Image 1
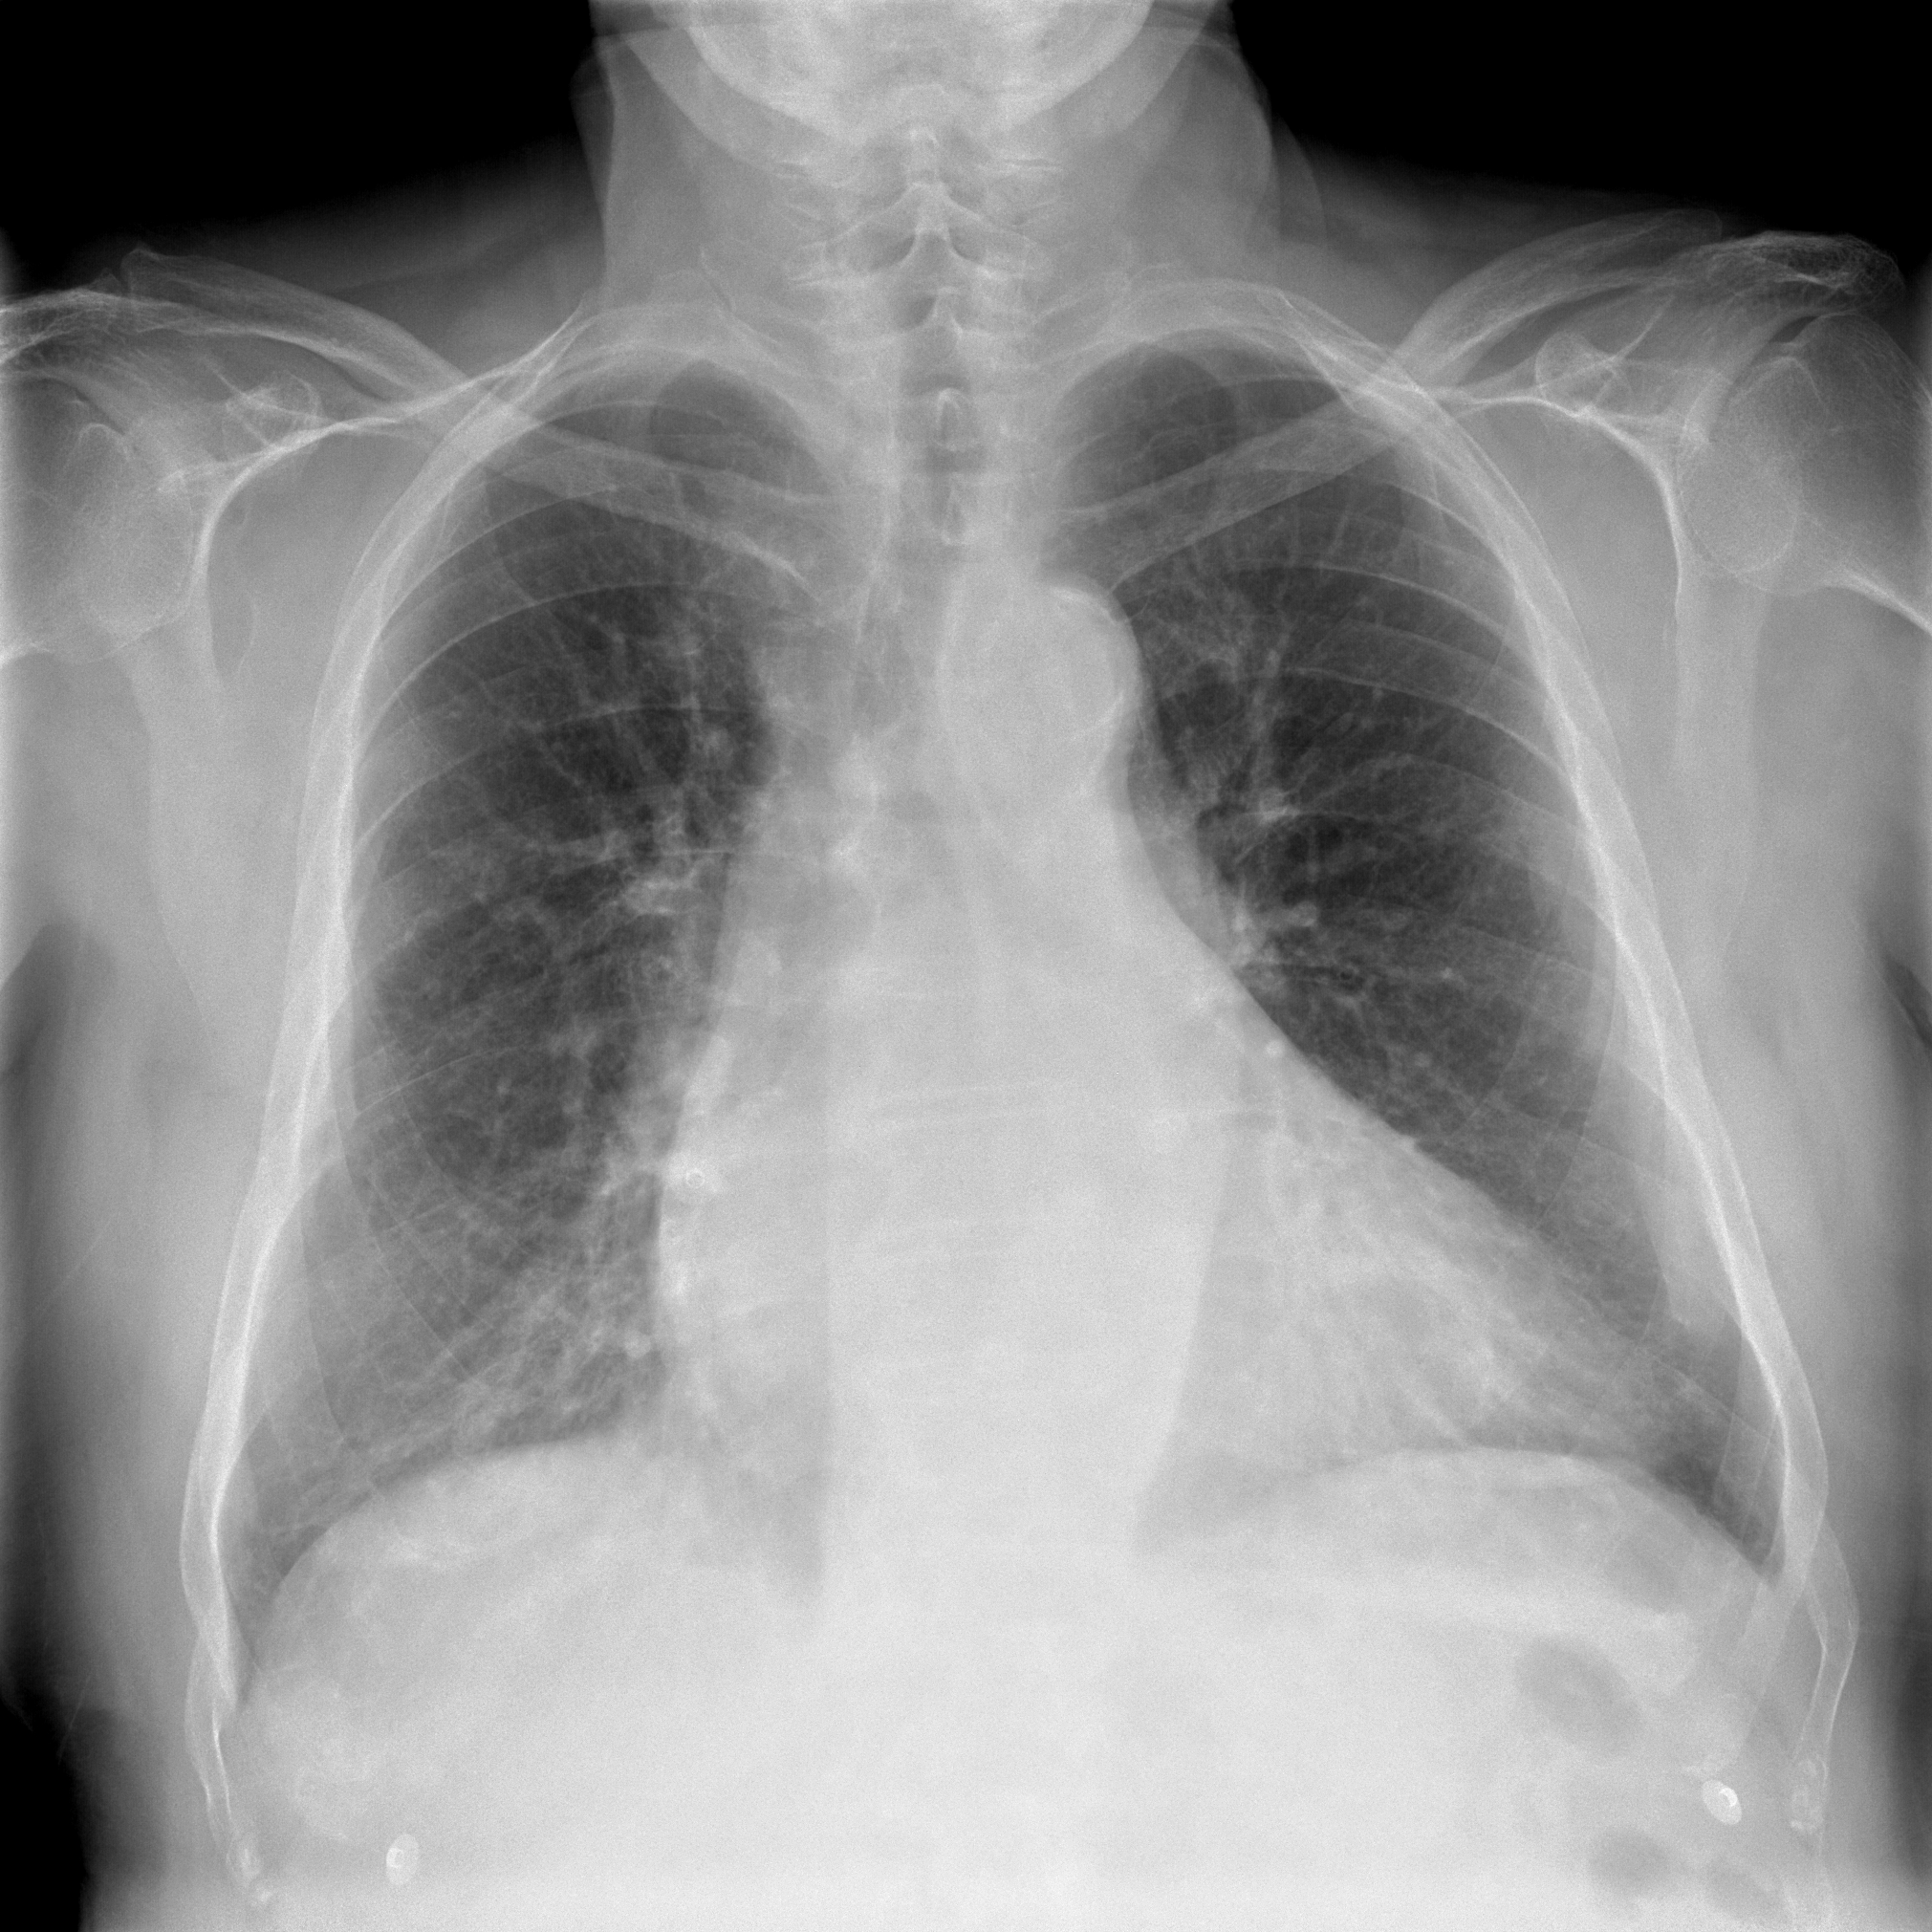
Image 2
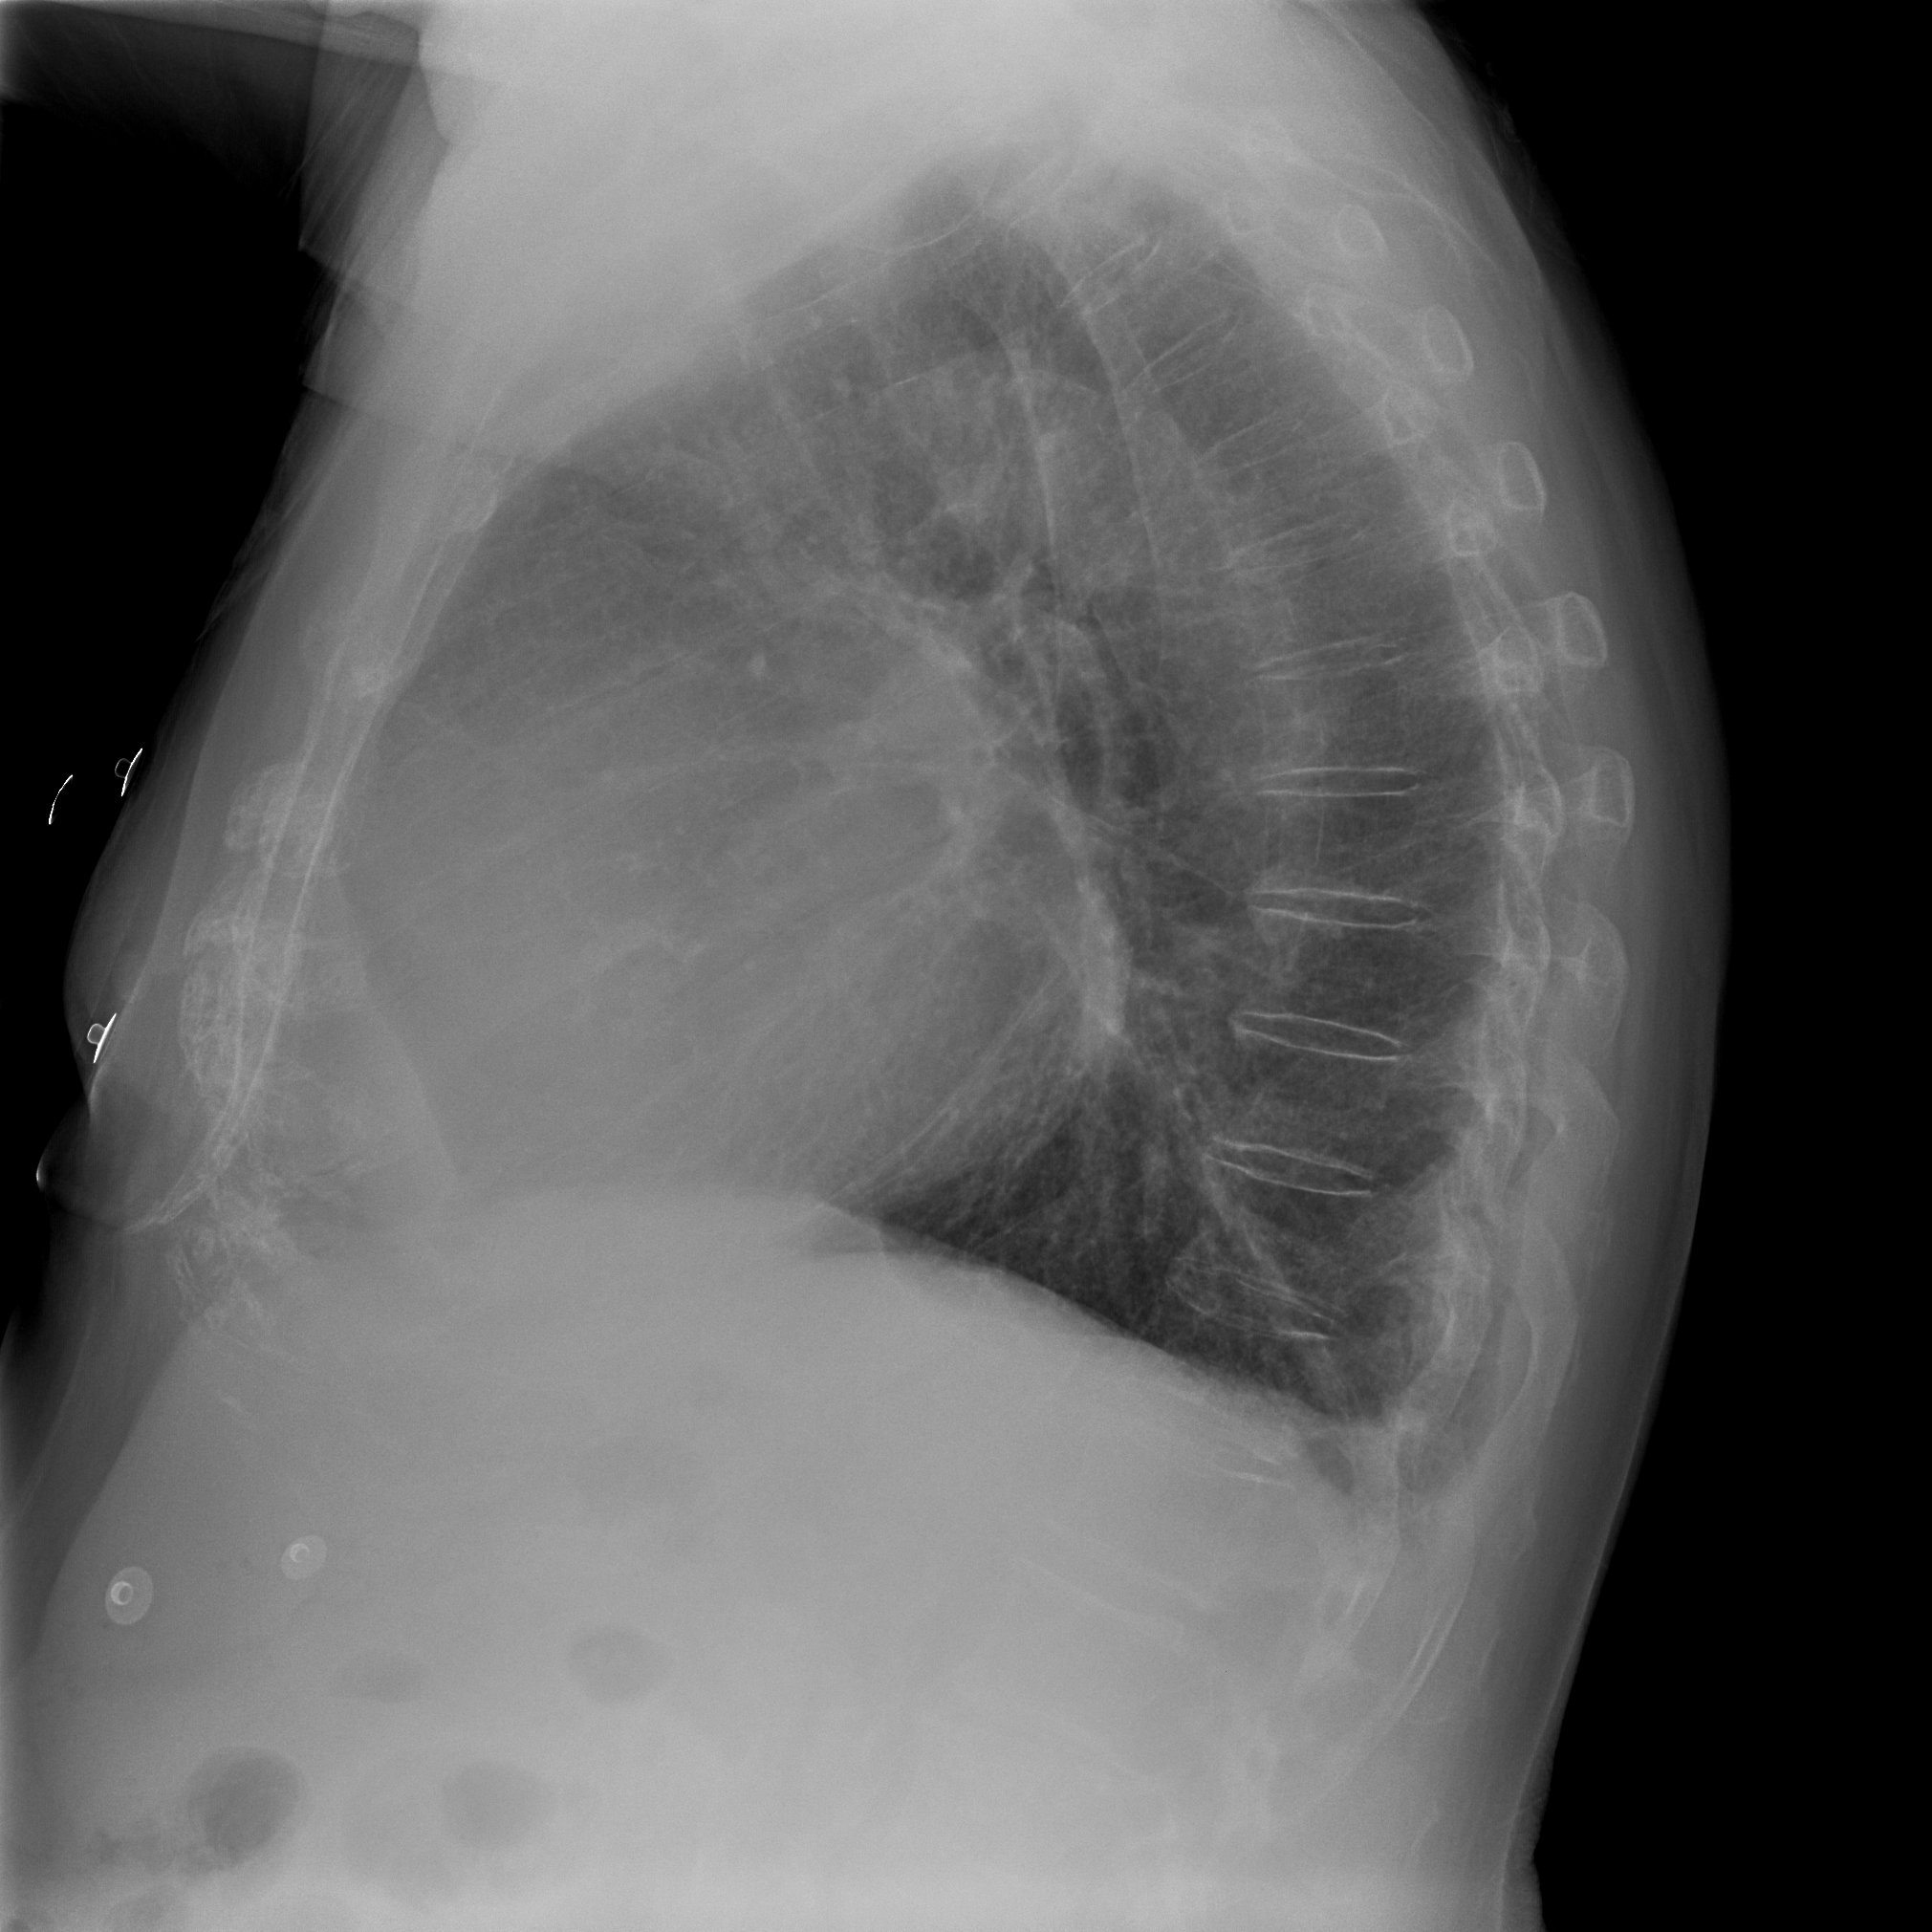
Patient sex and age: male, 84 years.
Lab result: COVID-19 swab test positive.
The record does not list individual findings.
Two chest films of the same patient: PA (Image 1), lateral (Image 2).
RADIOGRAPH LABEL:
Abnormal finding present.